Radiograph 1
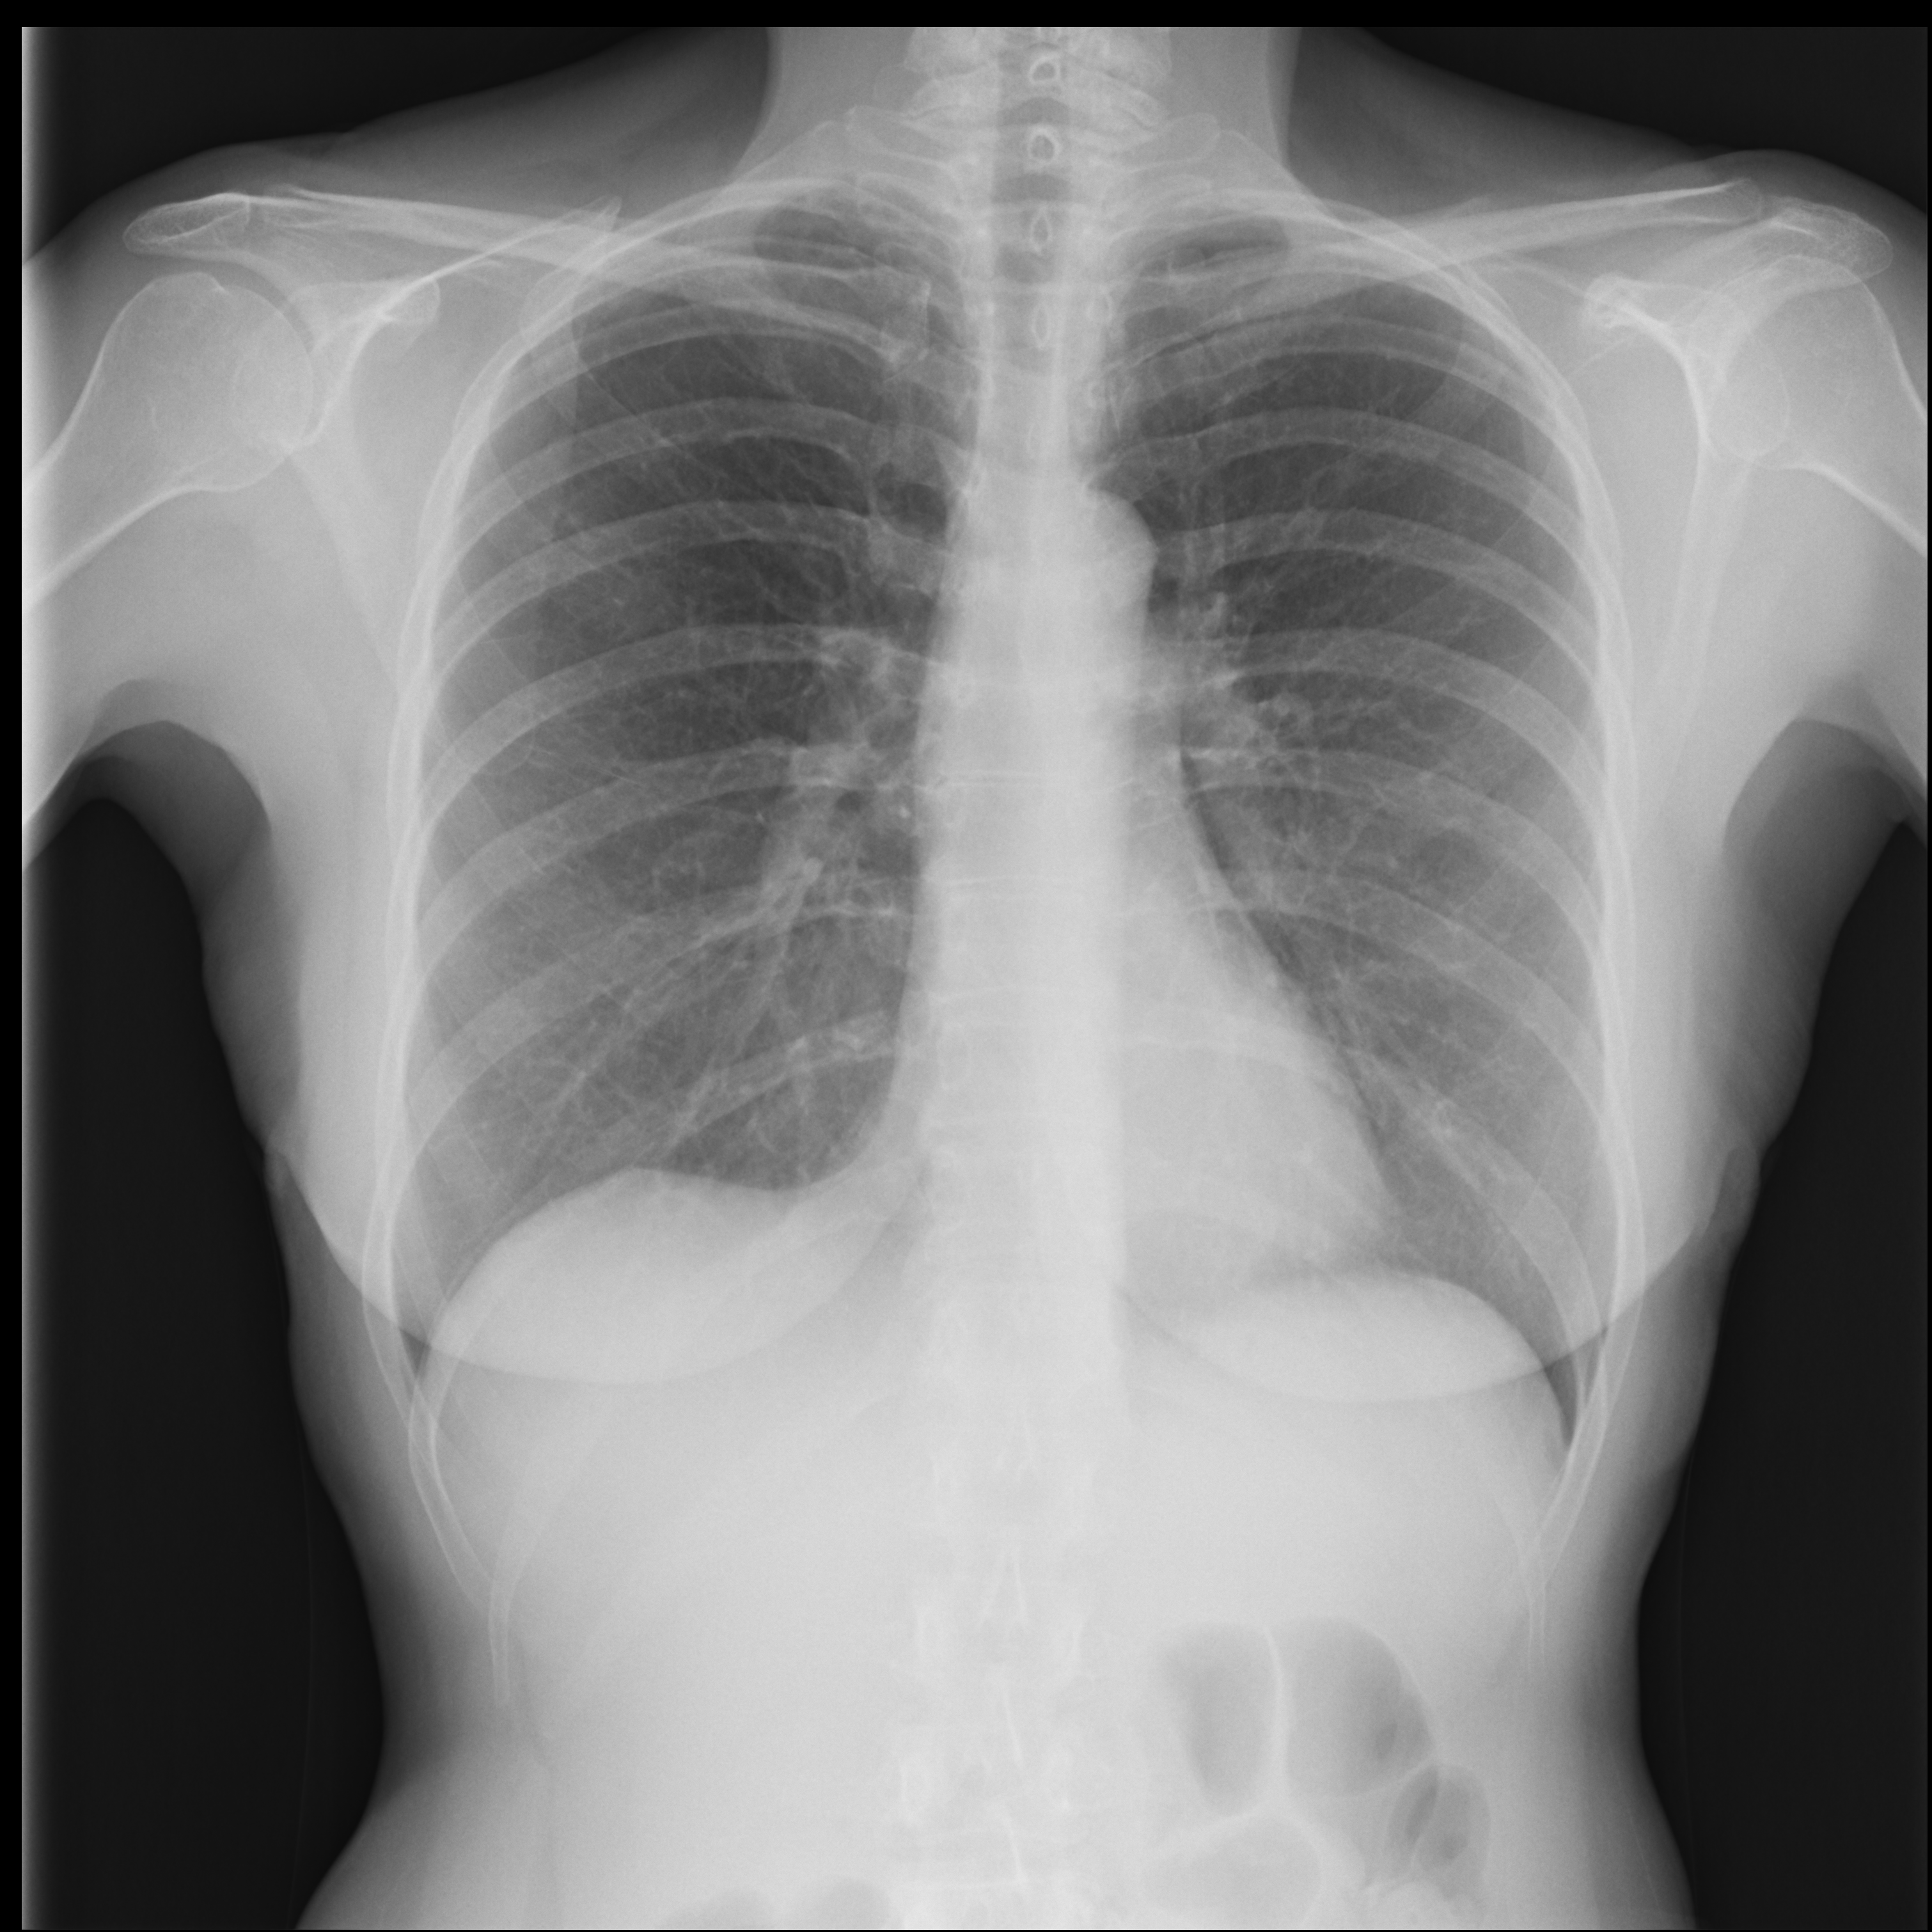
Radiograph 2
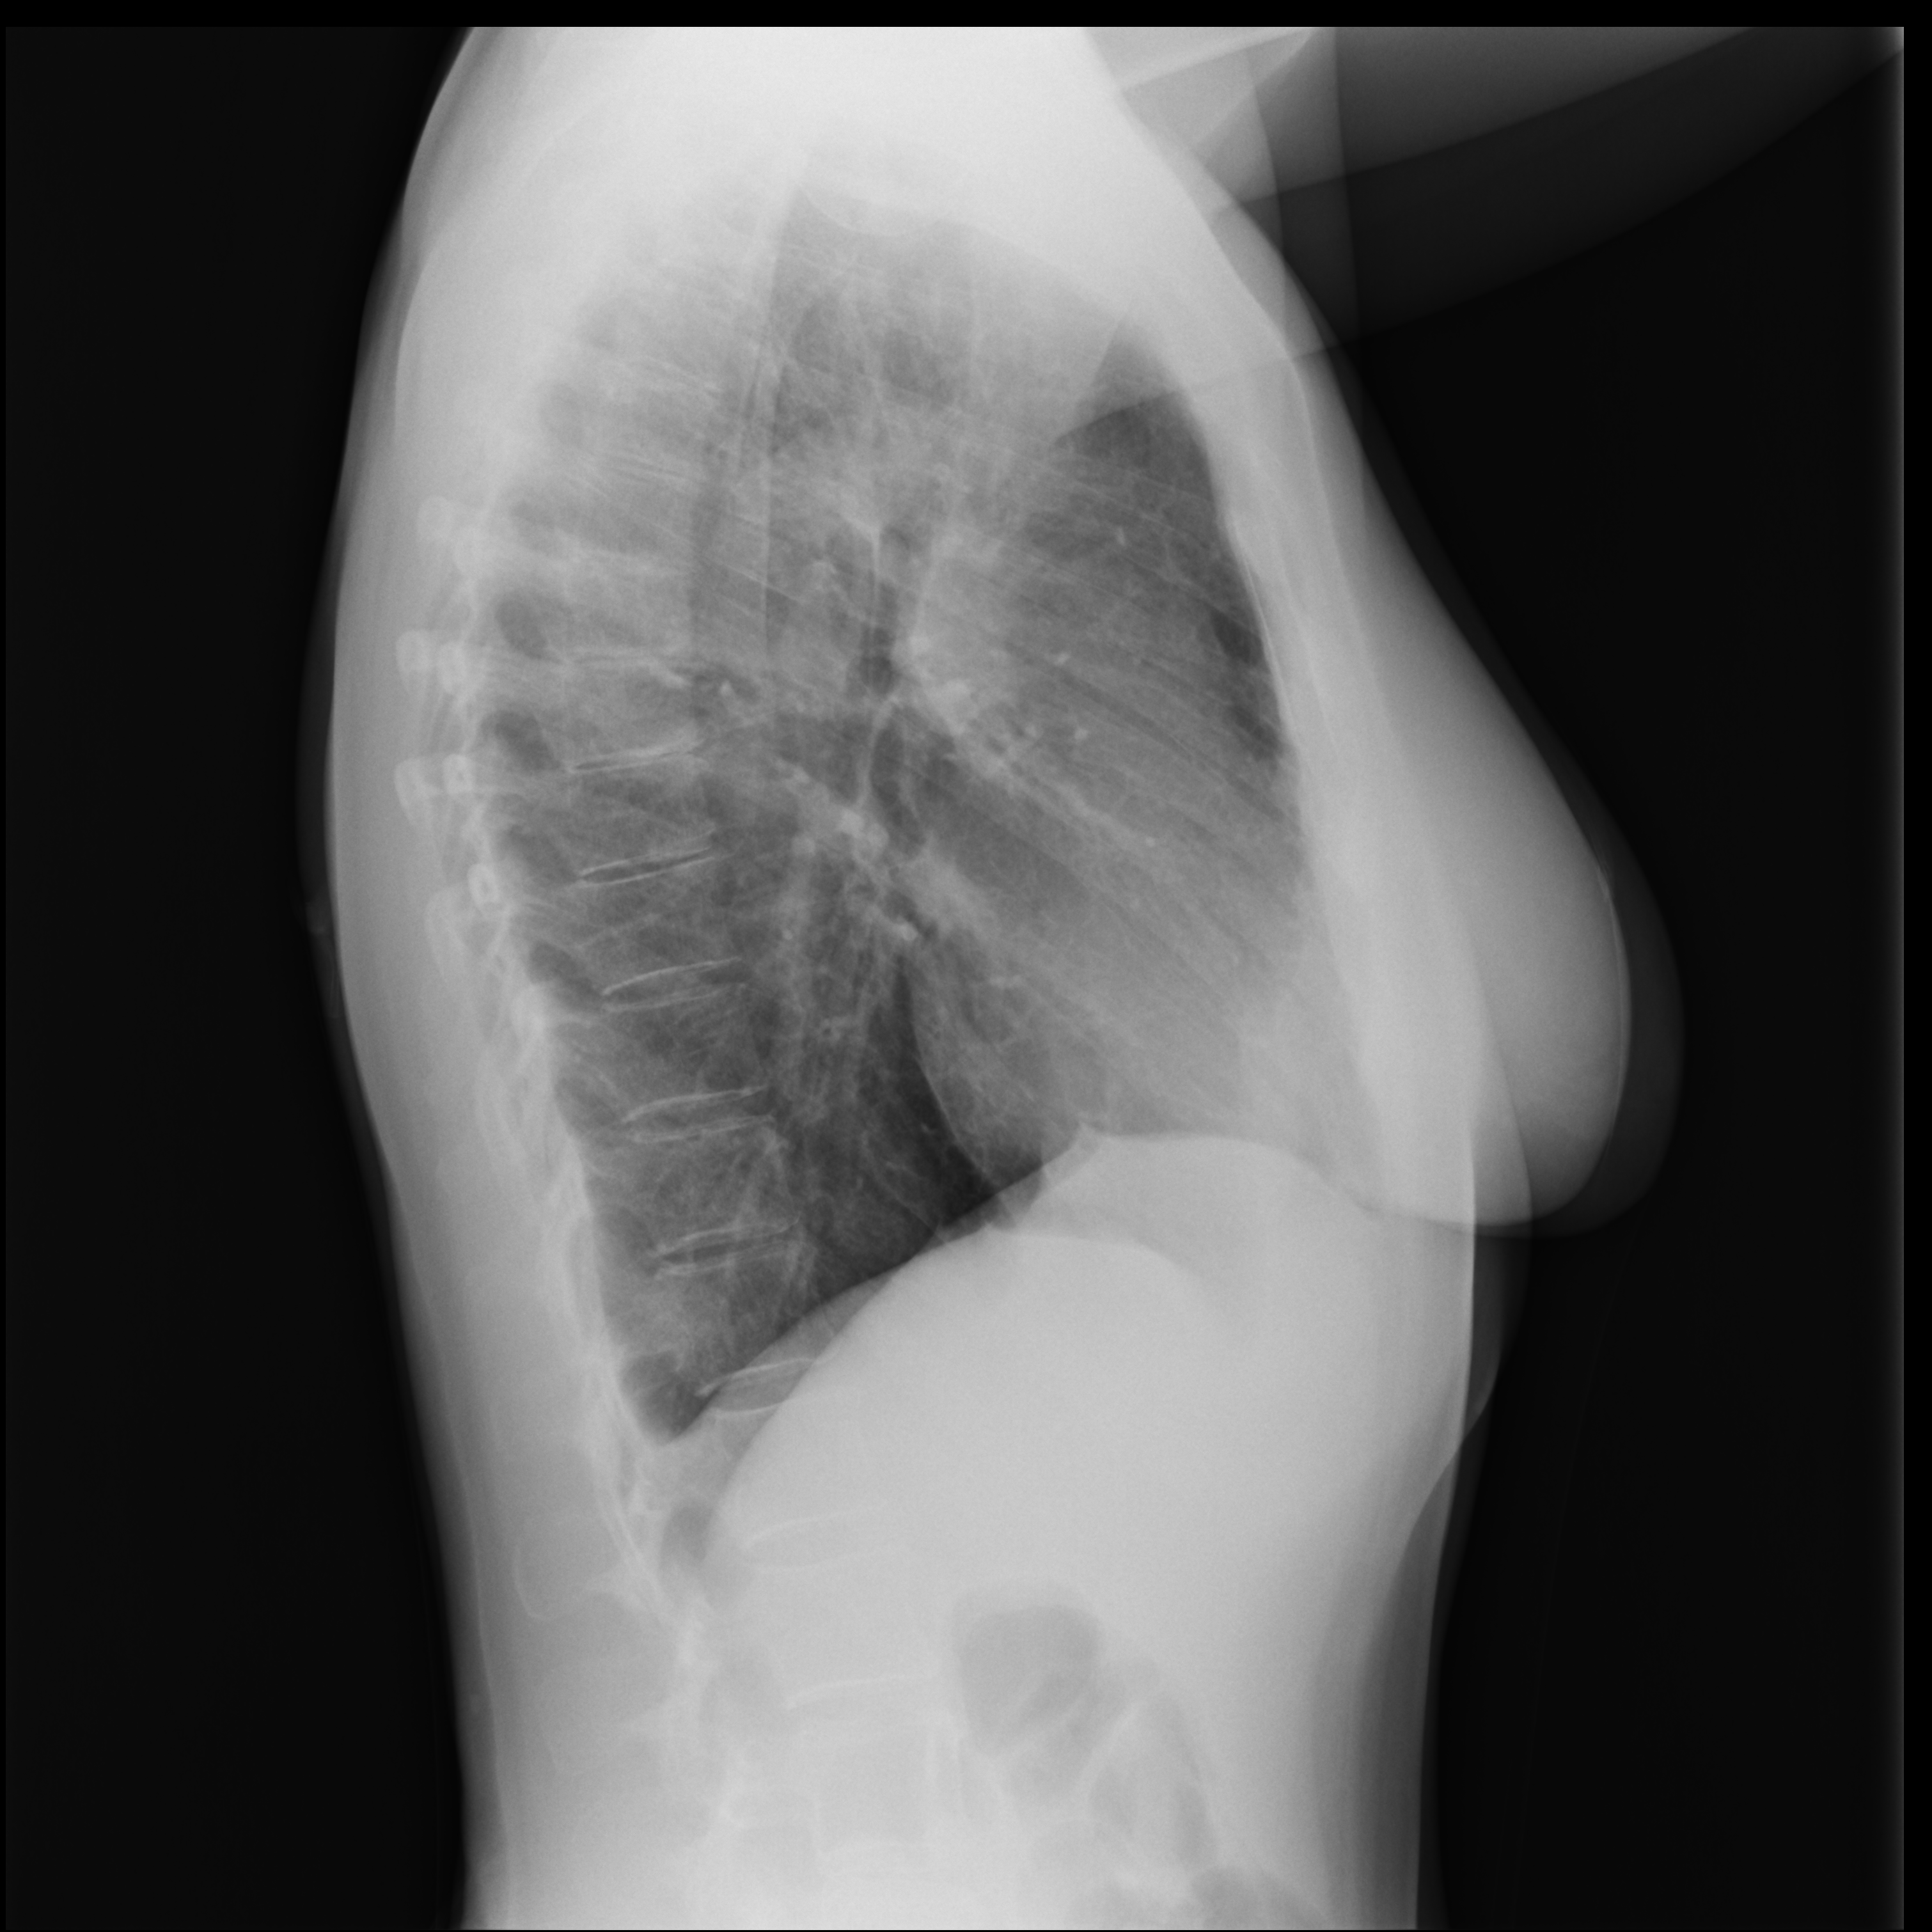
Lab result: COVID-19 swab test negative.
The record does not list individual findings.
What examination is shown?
Examination: chest radiography. Views: PA (Radiograph 1), lateral (Radiograph 2).
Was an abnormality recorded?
No. According to the record, there is no apparent lung pathology.